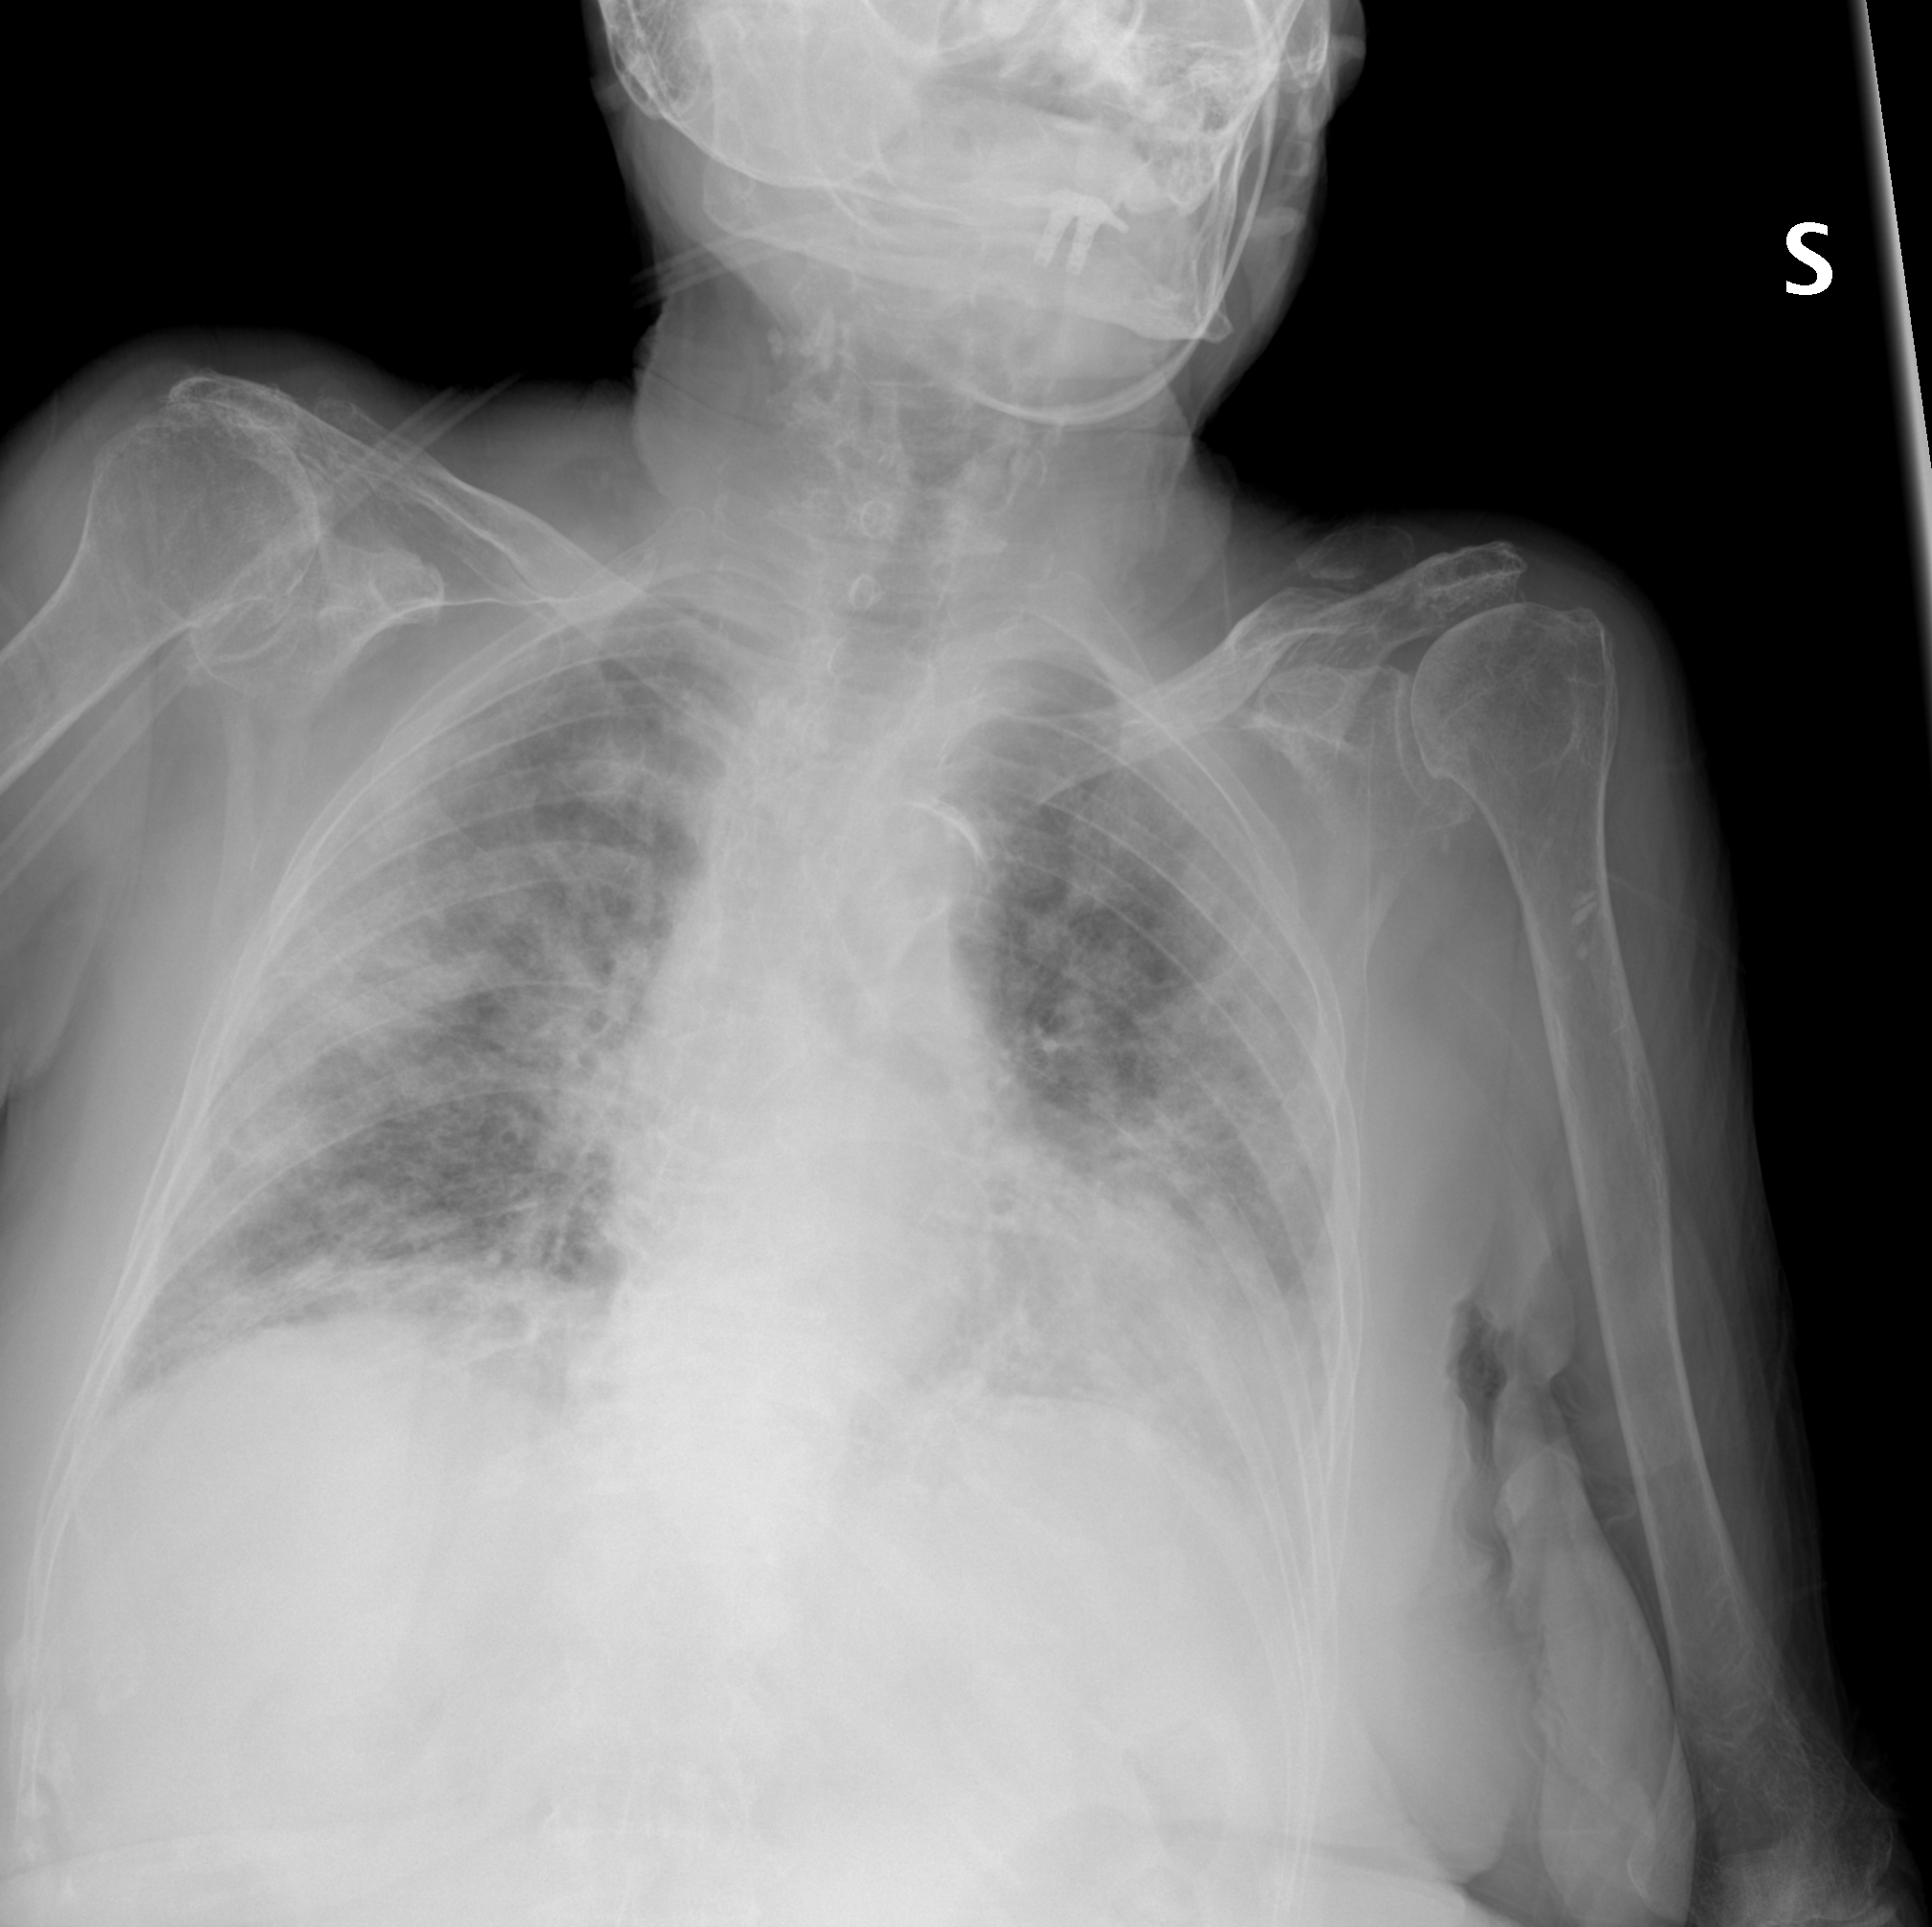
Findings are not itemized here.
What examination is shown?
Plain film of the chest, anteroposterior (AP) view.
Laboratory testing of a nasopharyngeal swab was positive for SARS-CoV-2.